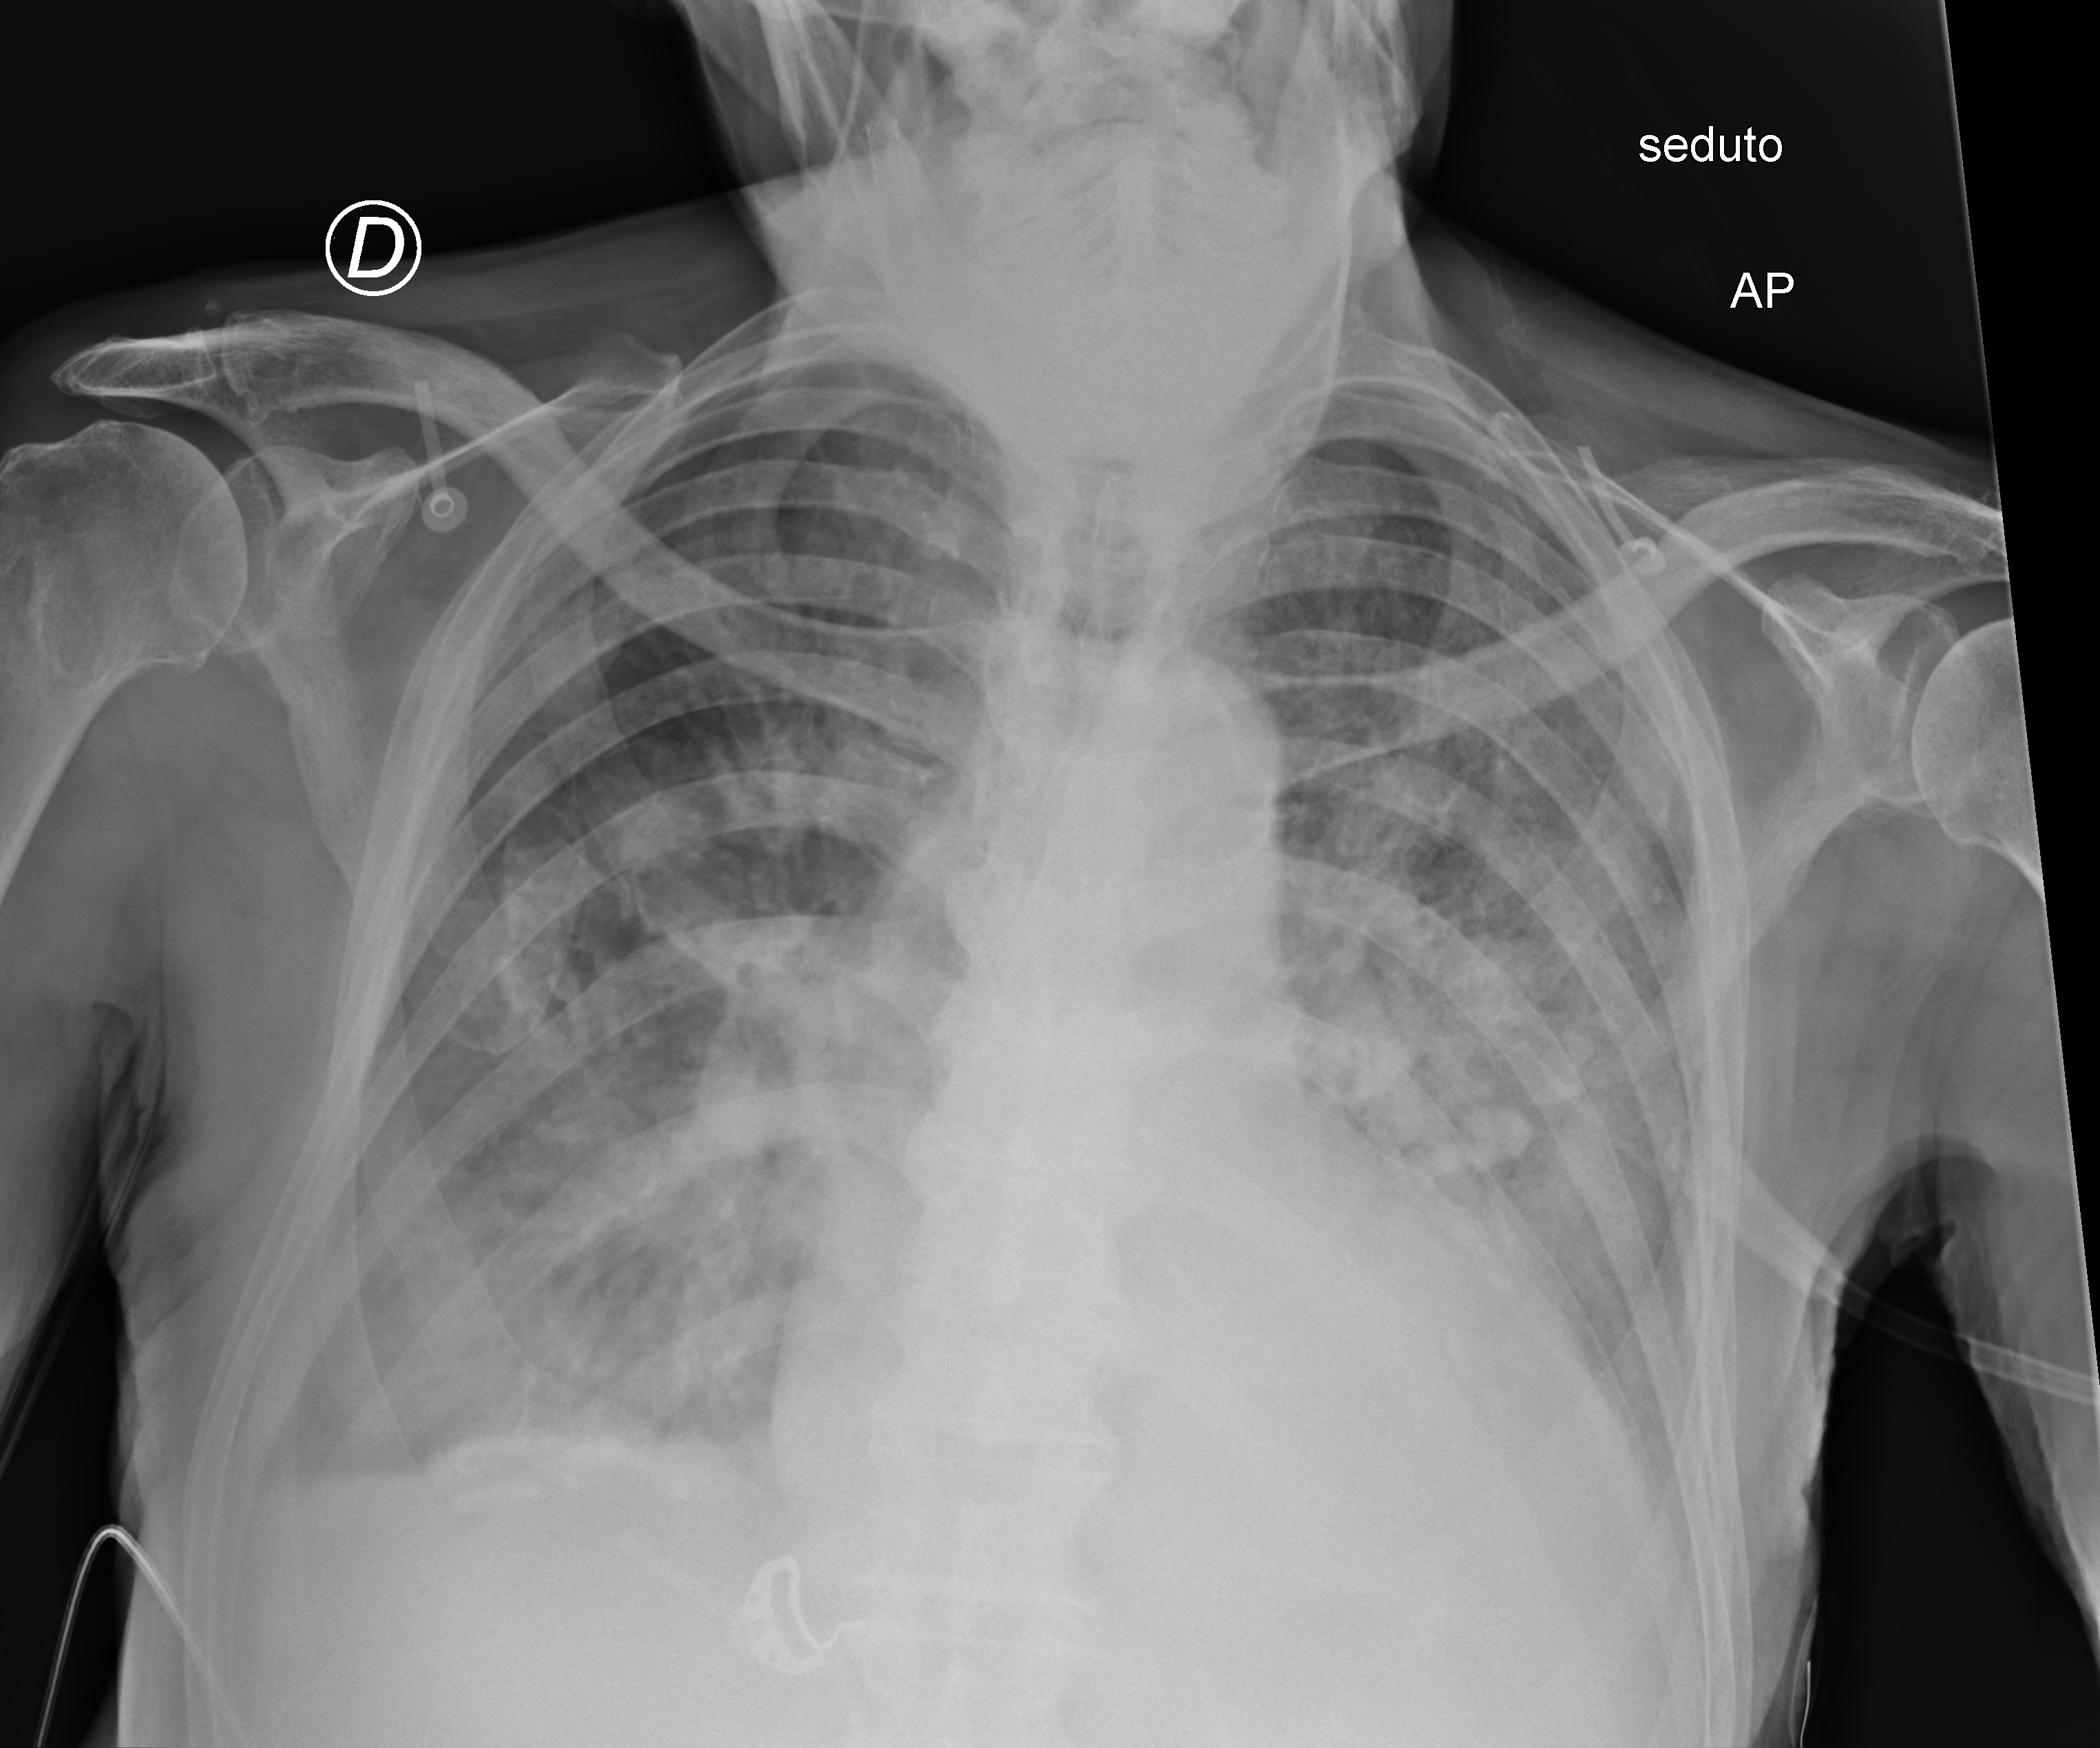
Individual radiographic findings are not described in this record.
Study: chest radiograph
View: AP
SARS-CoV-2 swab result: negative
Finding label: abnormal (finding recorded)